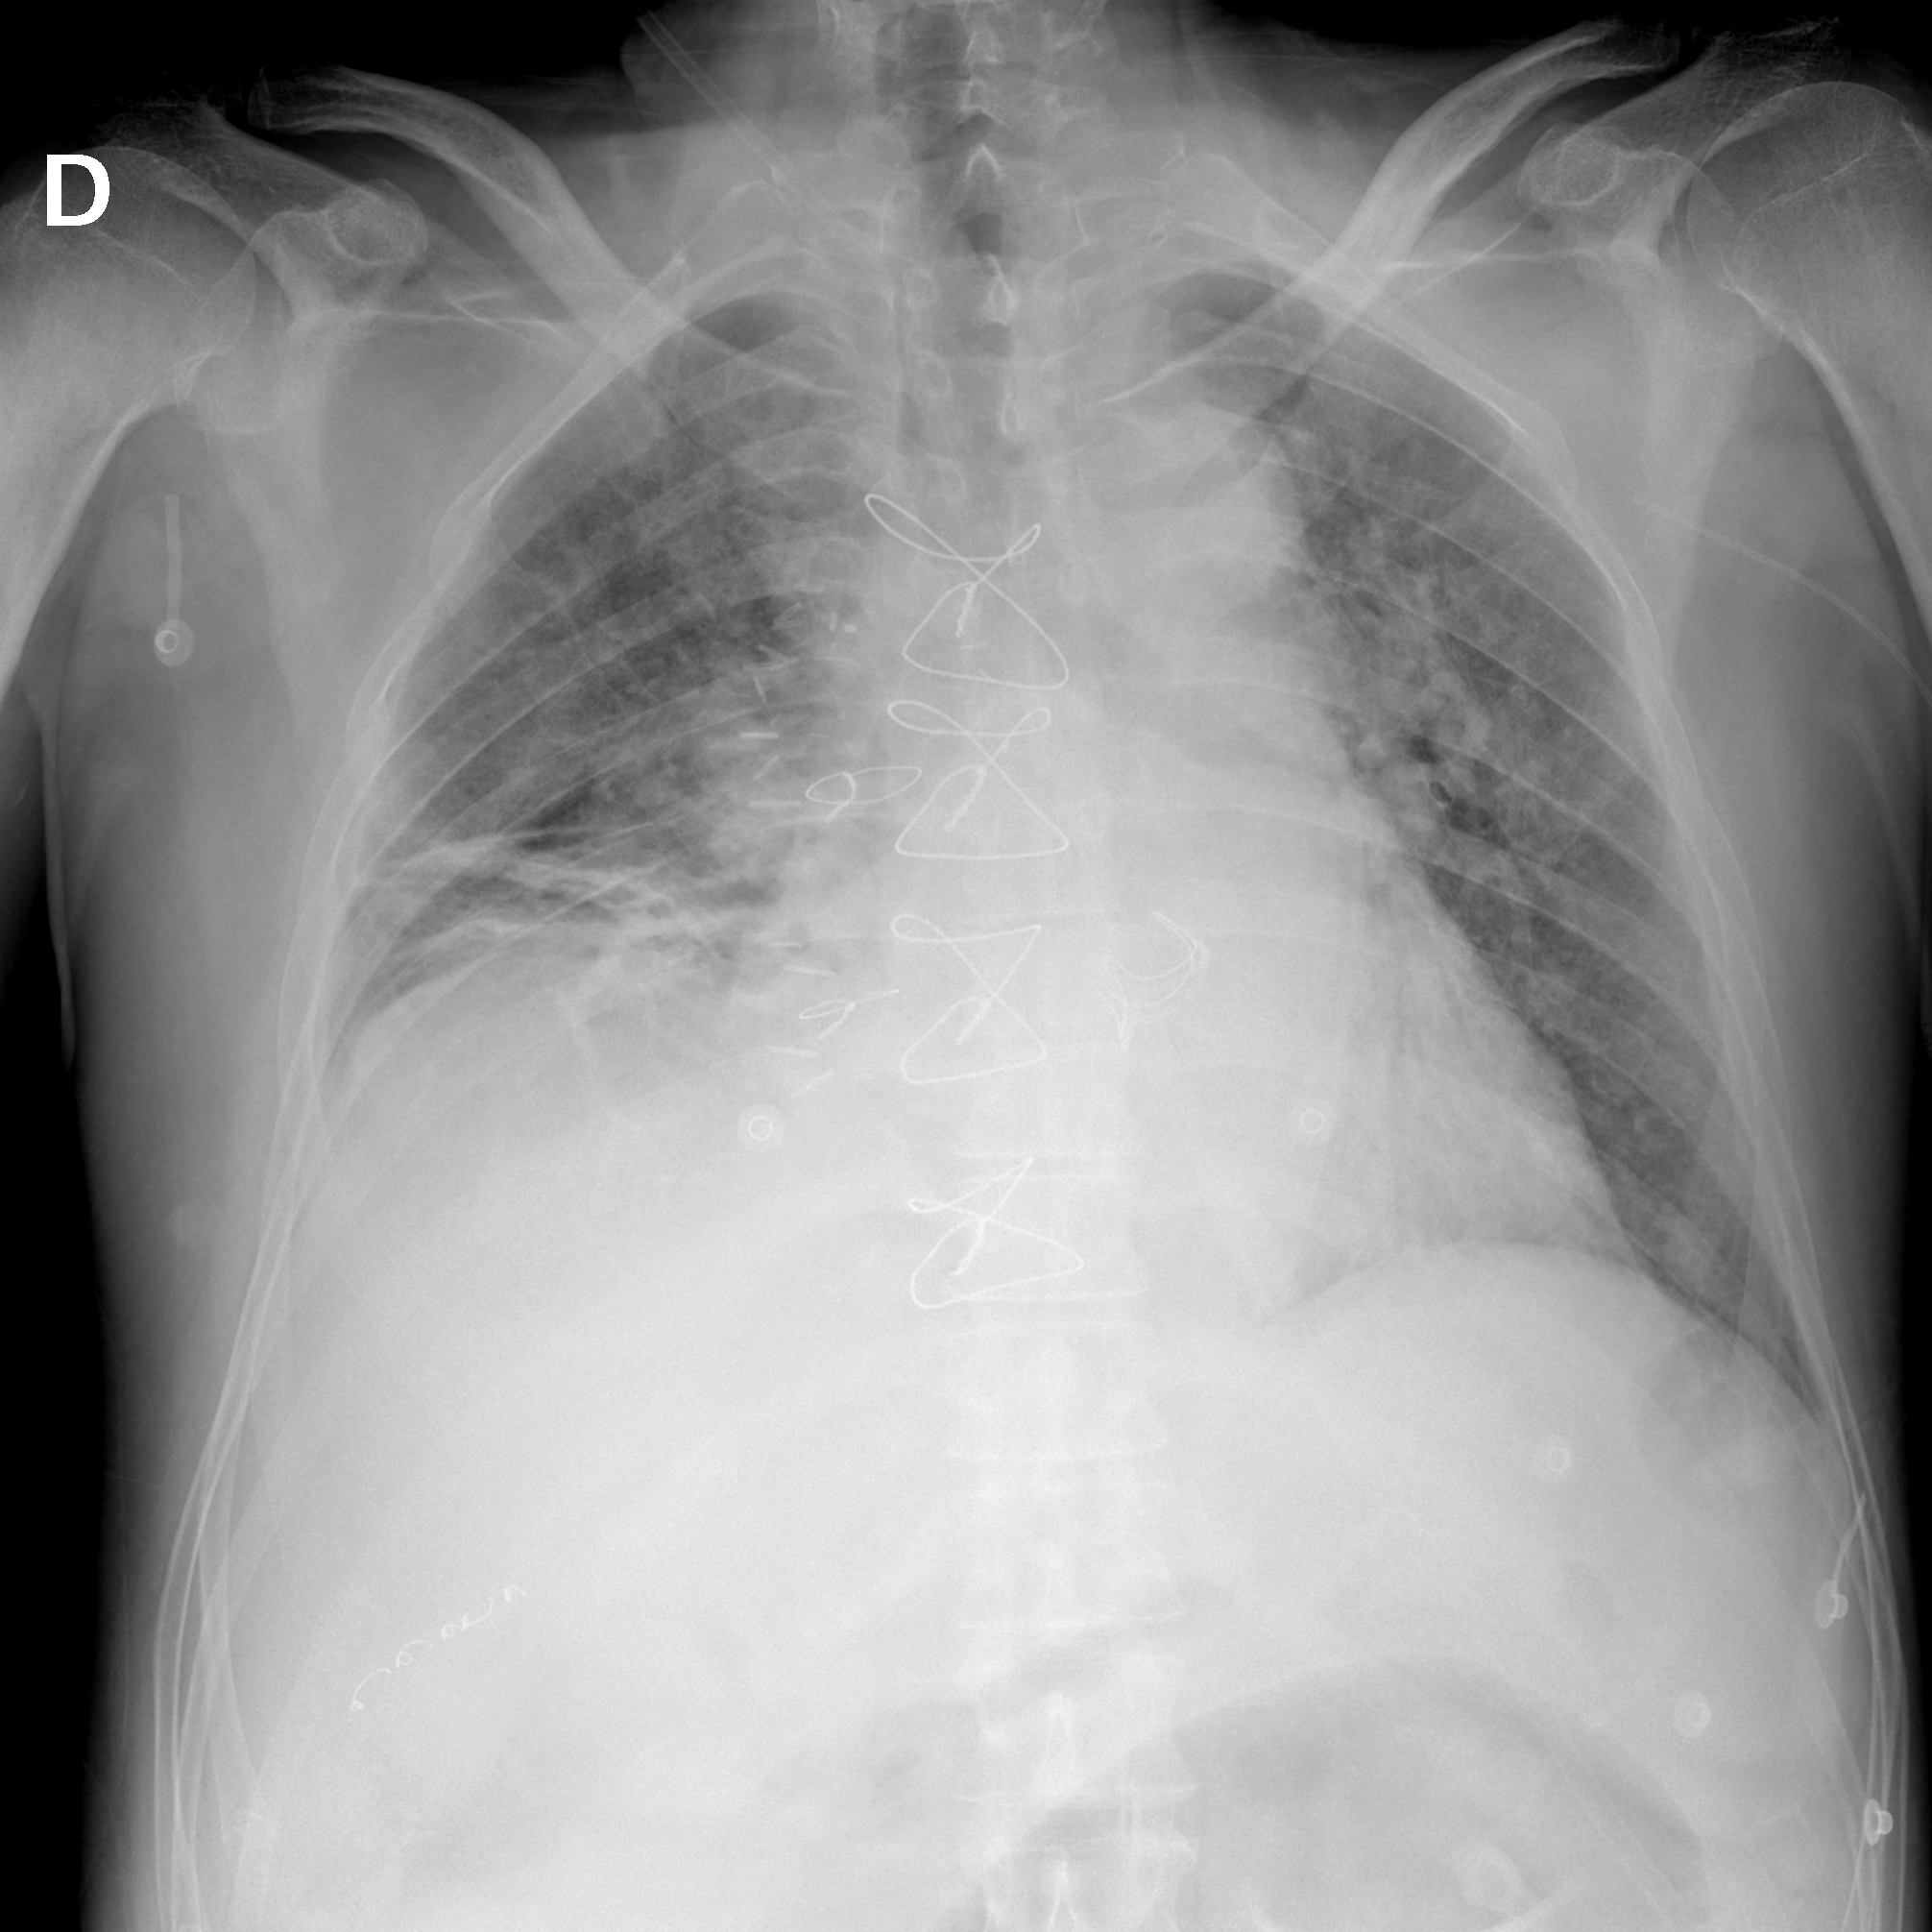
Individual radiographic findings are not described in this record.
CXR, anteroposterior (AP).
LABORATORY (SARS-CoV-2, nasopharyngeal swab):
Positive.